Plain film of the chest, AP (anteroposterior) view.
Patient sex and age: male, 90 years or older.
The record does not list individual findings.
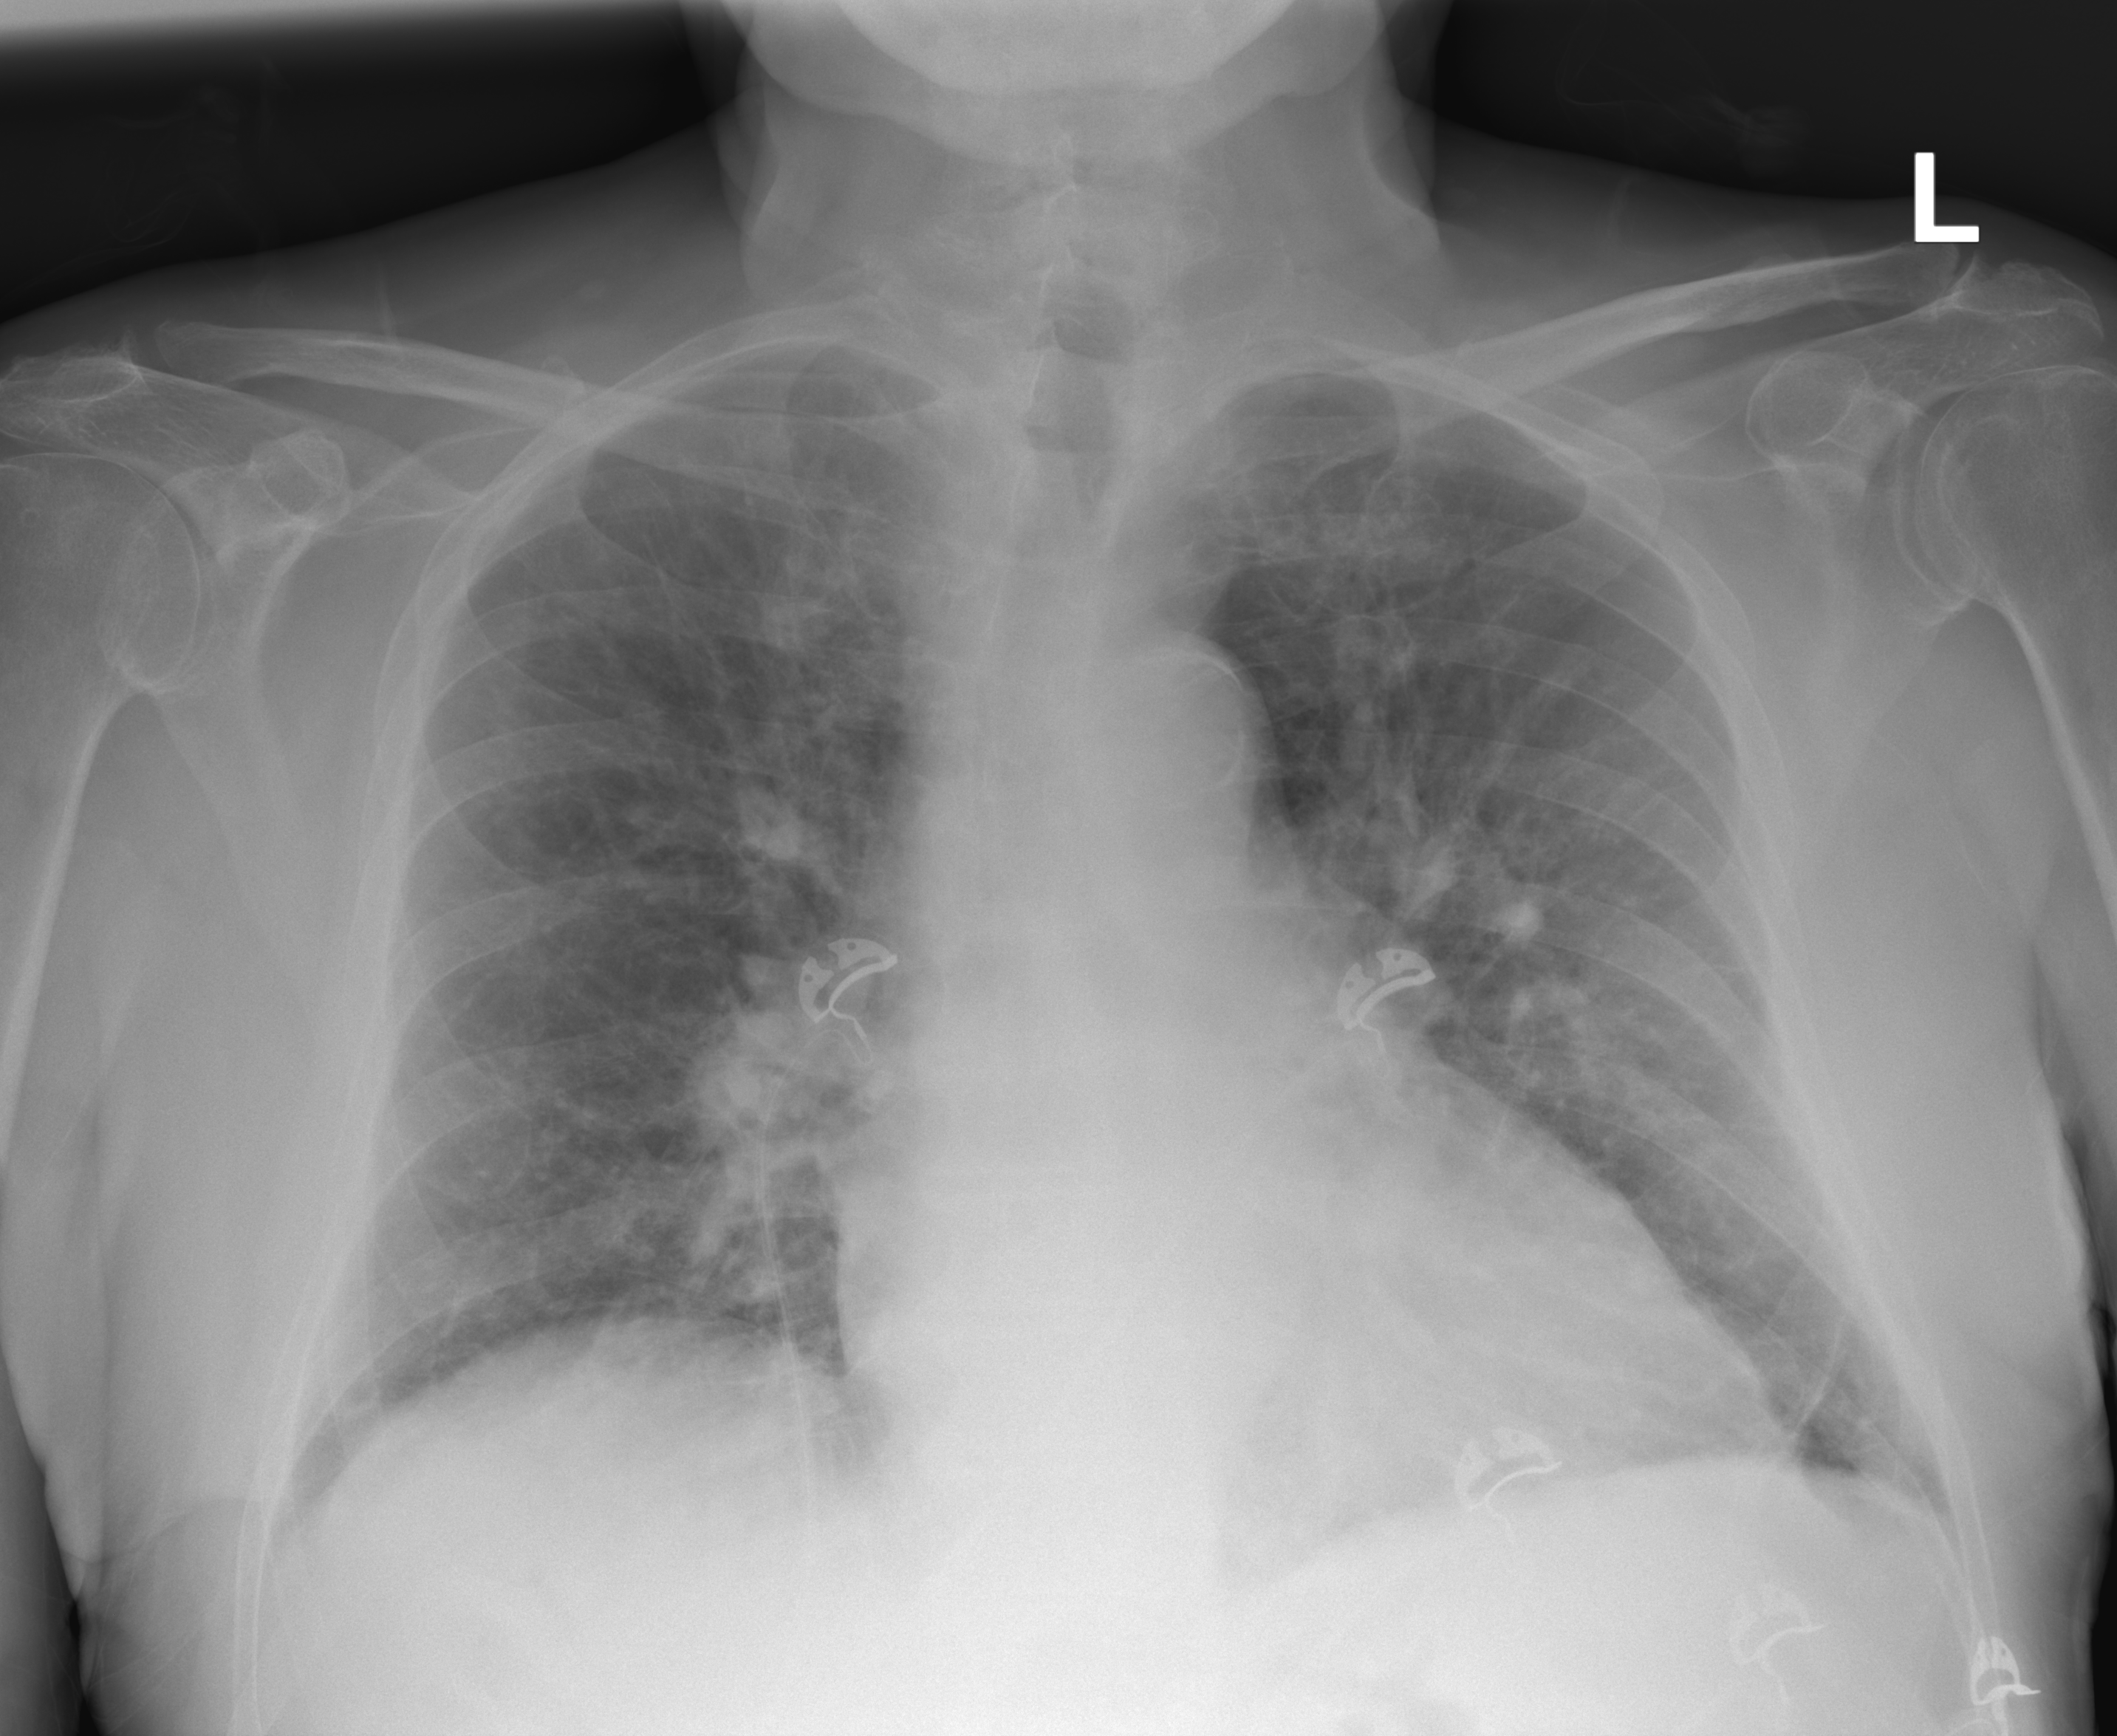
The patient tested positive for COVID-19 on a nasopharyngeal swab.
A radiological abnormality was recorded.